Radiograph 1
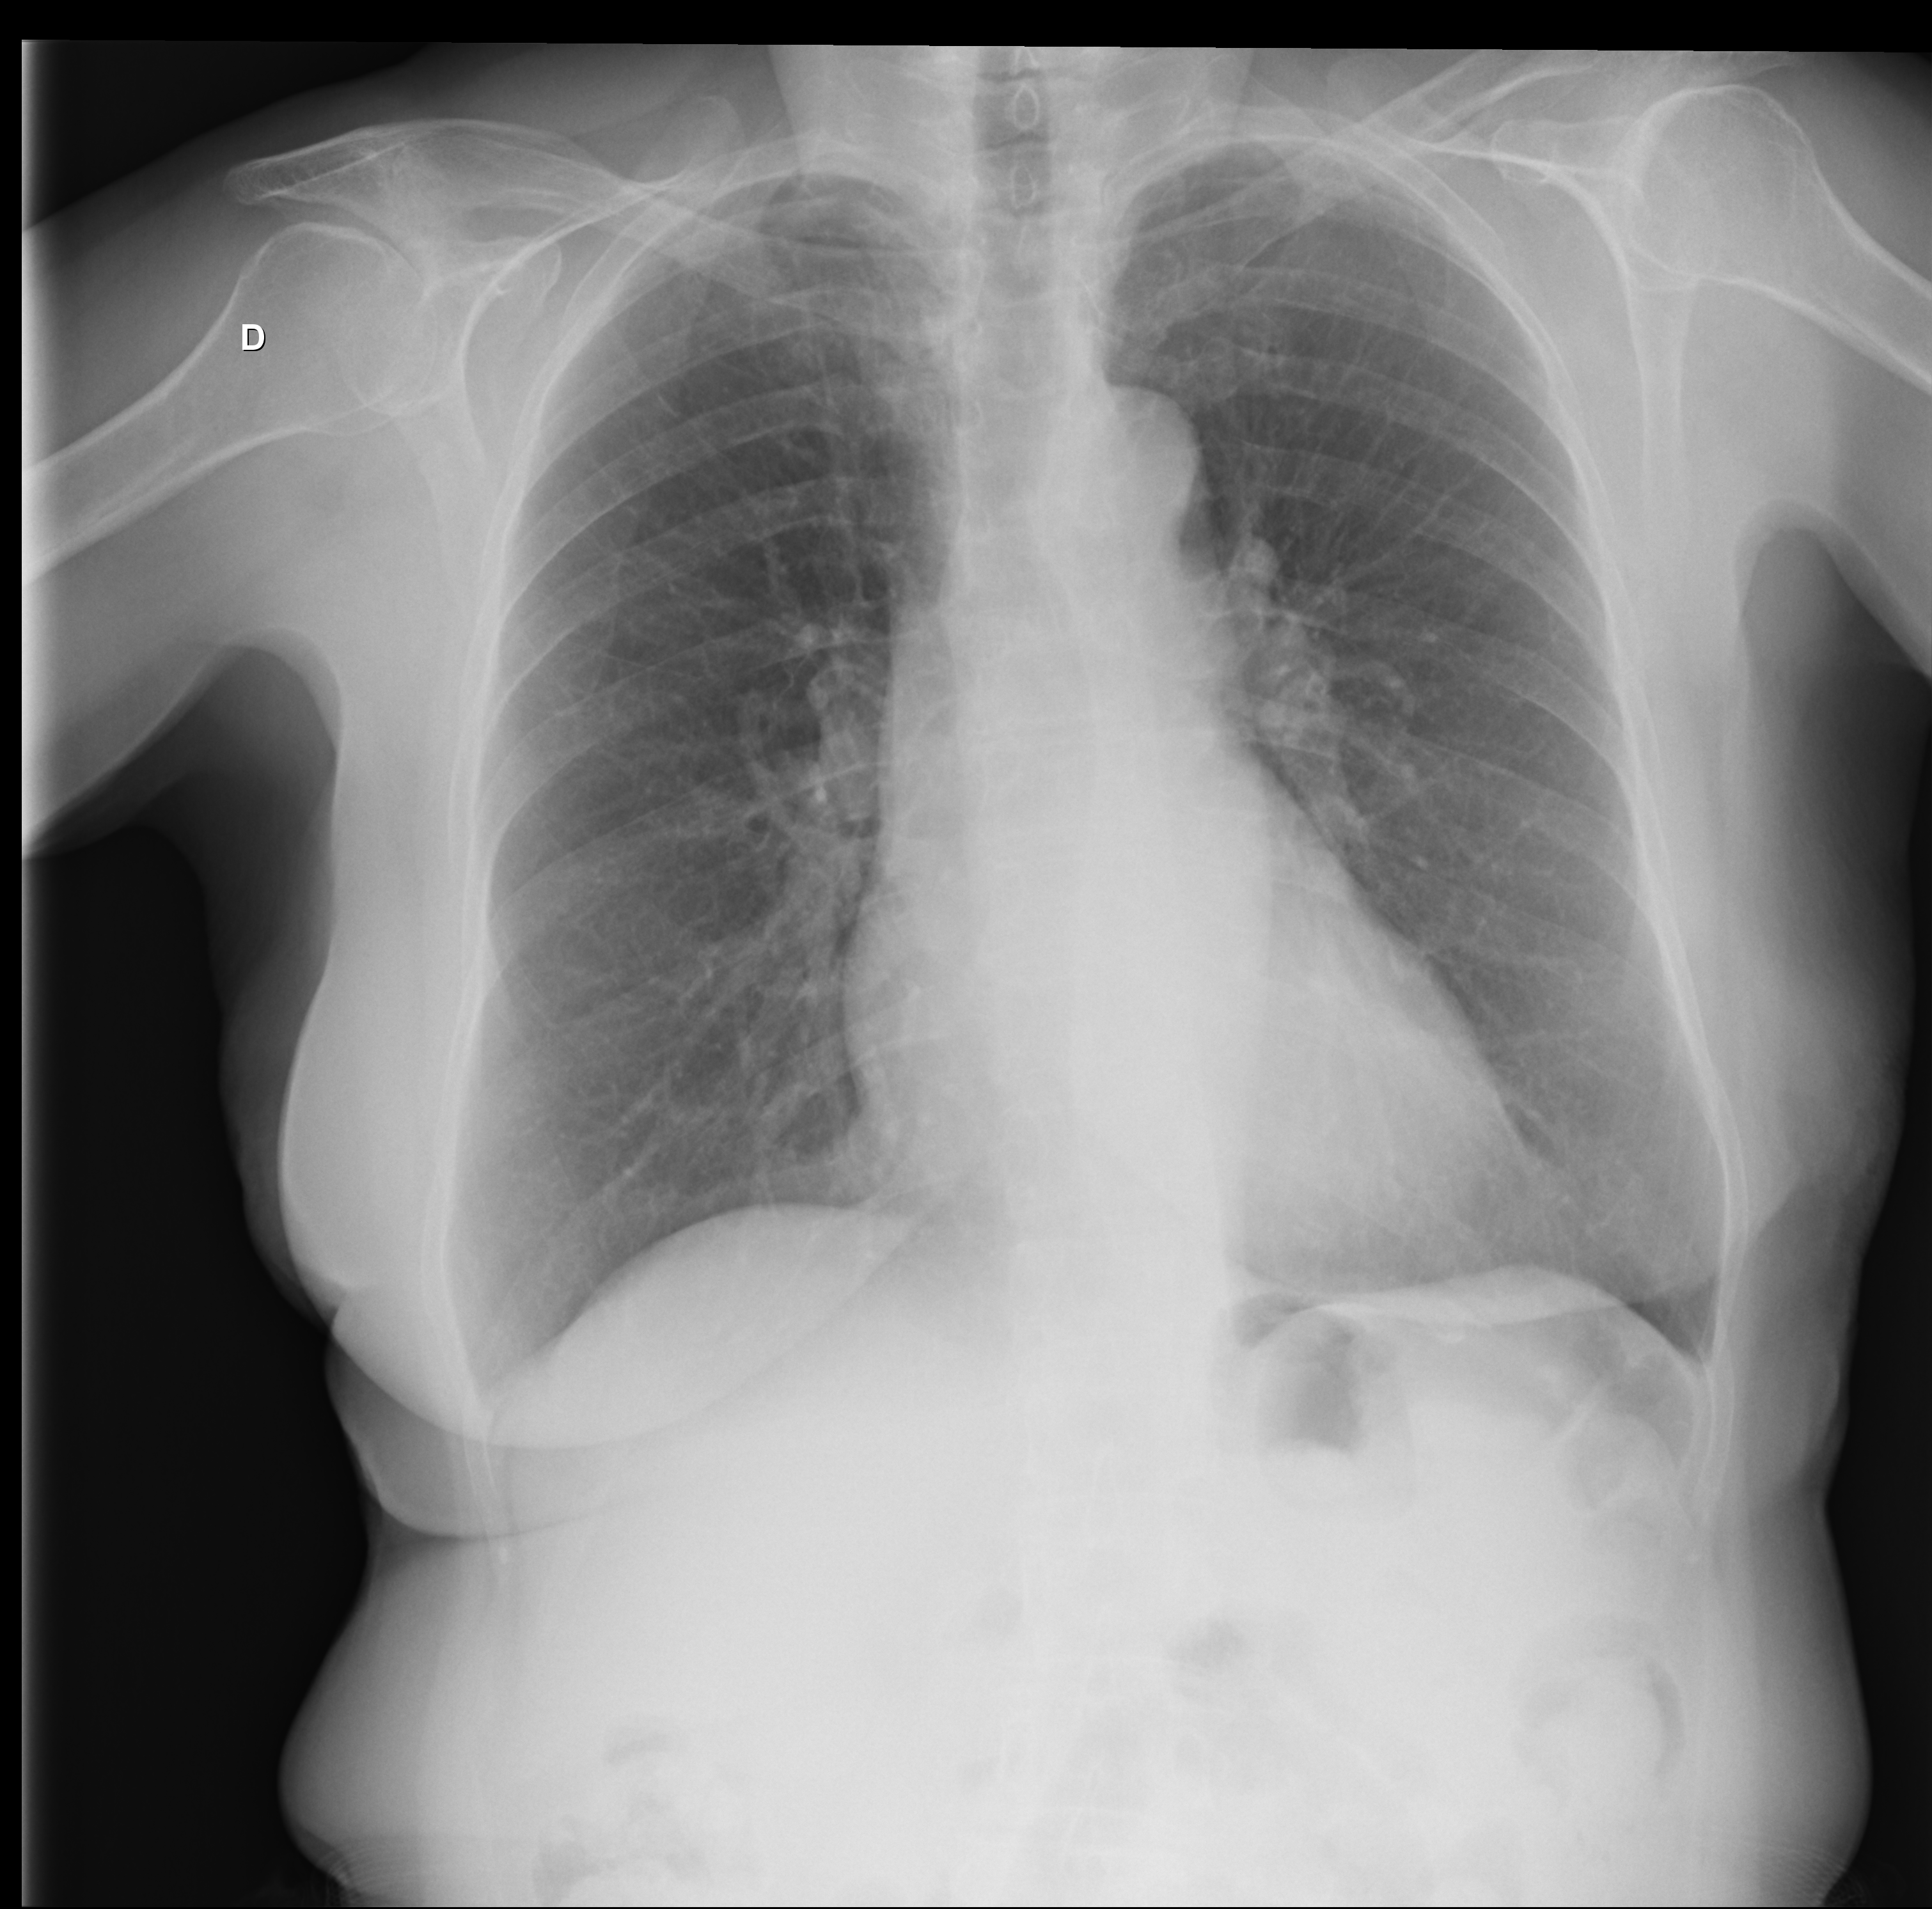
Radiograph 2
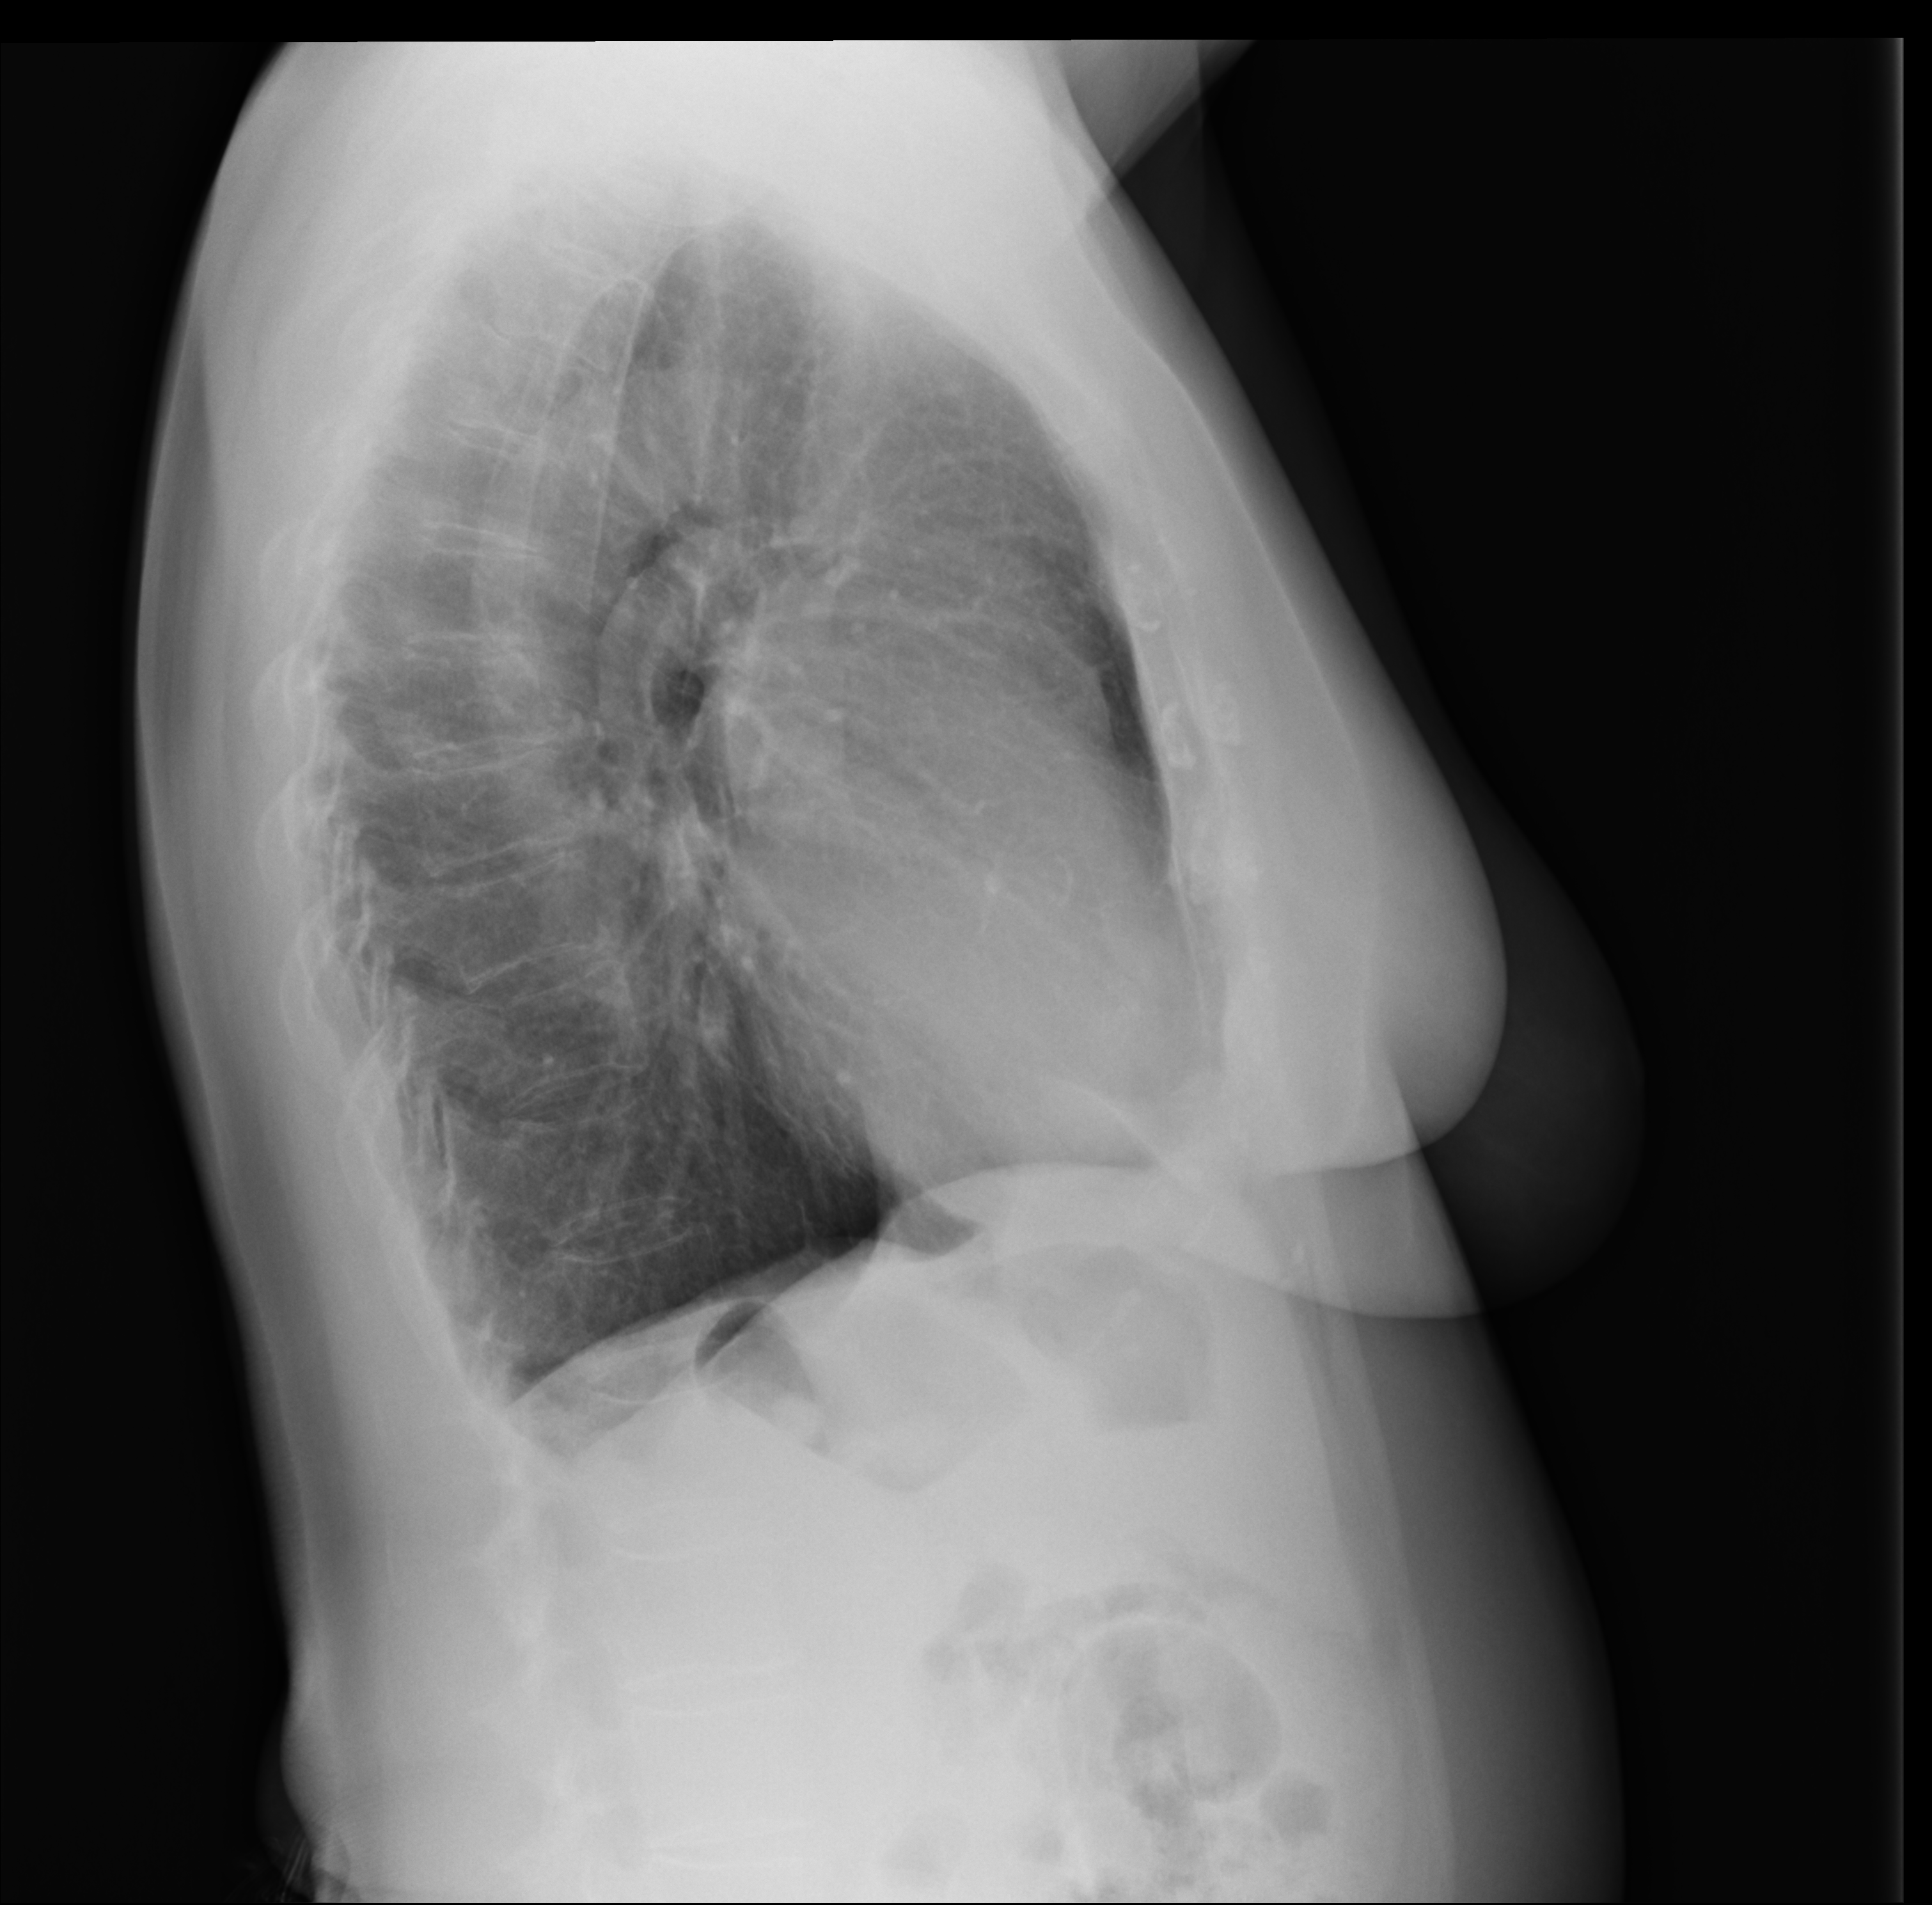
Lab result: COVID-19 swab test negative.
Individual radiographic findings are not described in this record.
Examination: chest radiography. Views: PA (Radiograph 1), lateral (Radiograph 2).
No apparent lung abnormality was recorded.